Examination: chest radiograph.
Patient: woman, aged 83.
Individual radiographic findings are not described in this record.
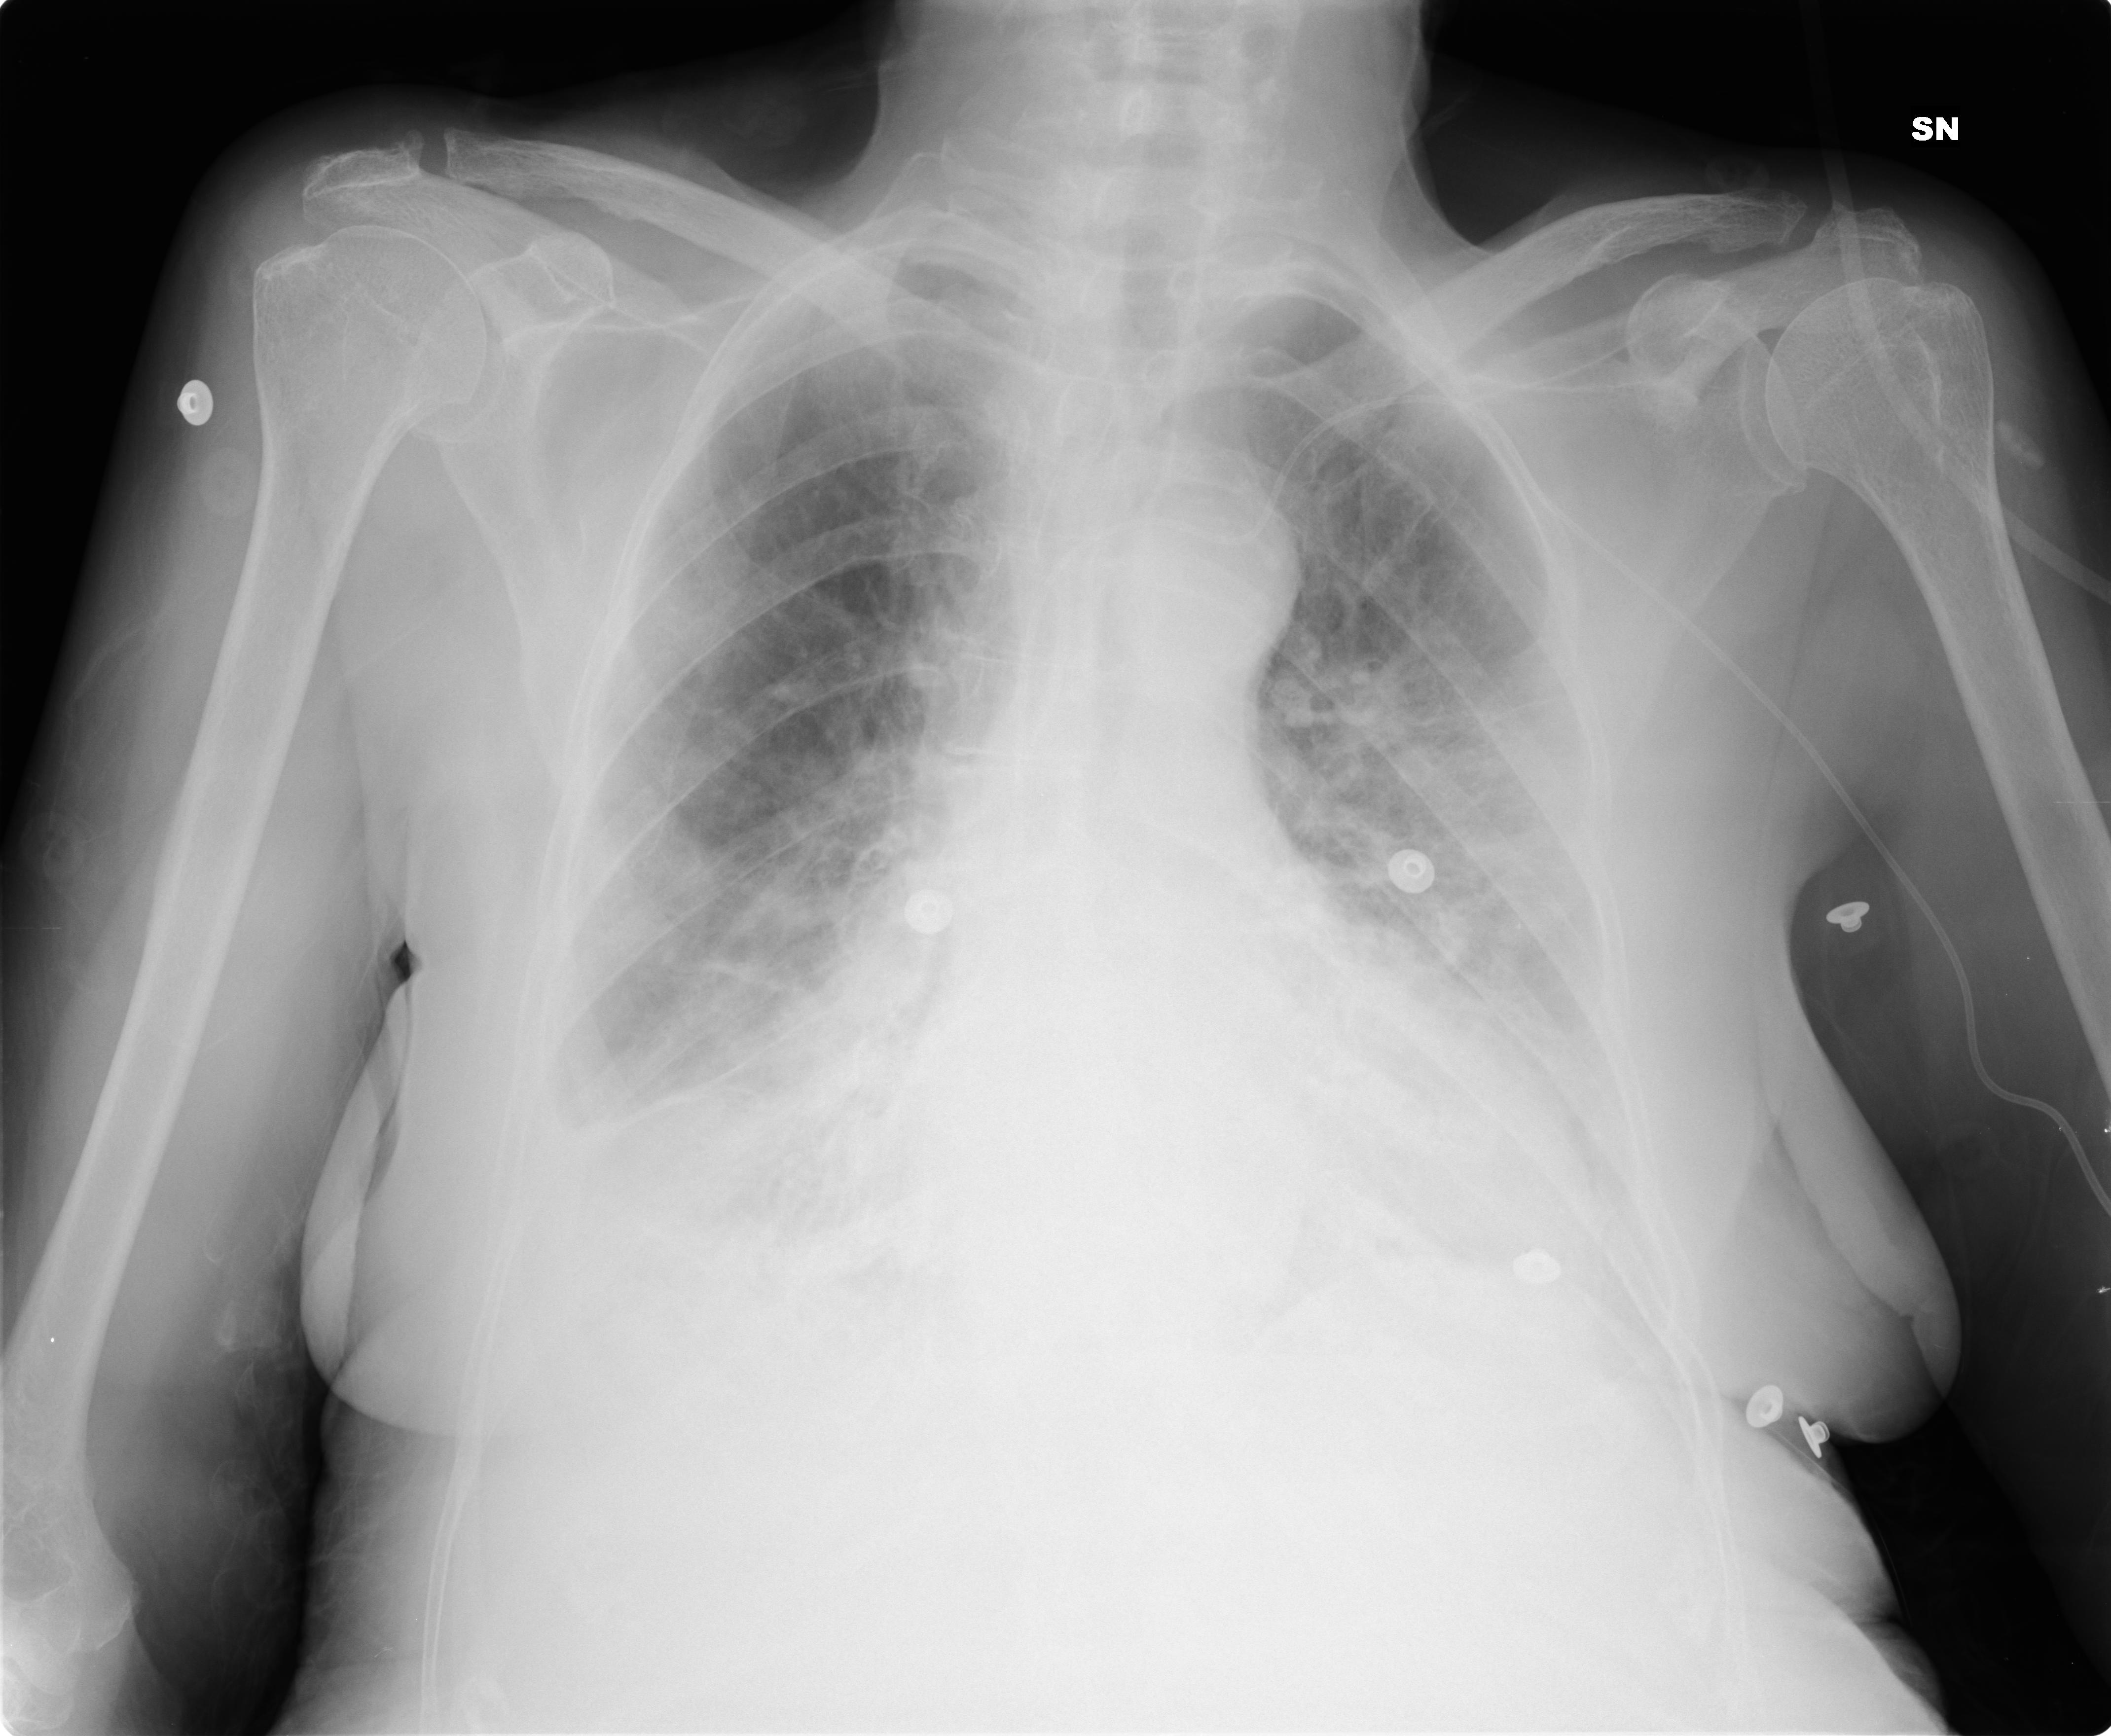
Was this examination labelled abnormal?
Yes. The examination was labelled abnormal by radiologists.
The patient's COVID-19 swab test came back positive.